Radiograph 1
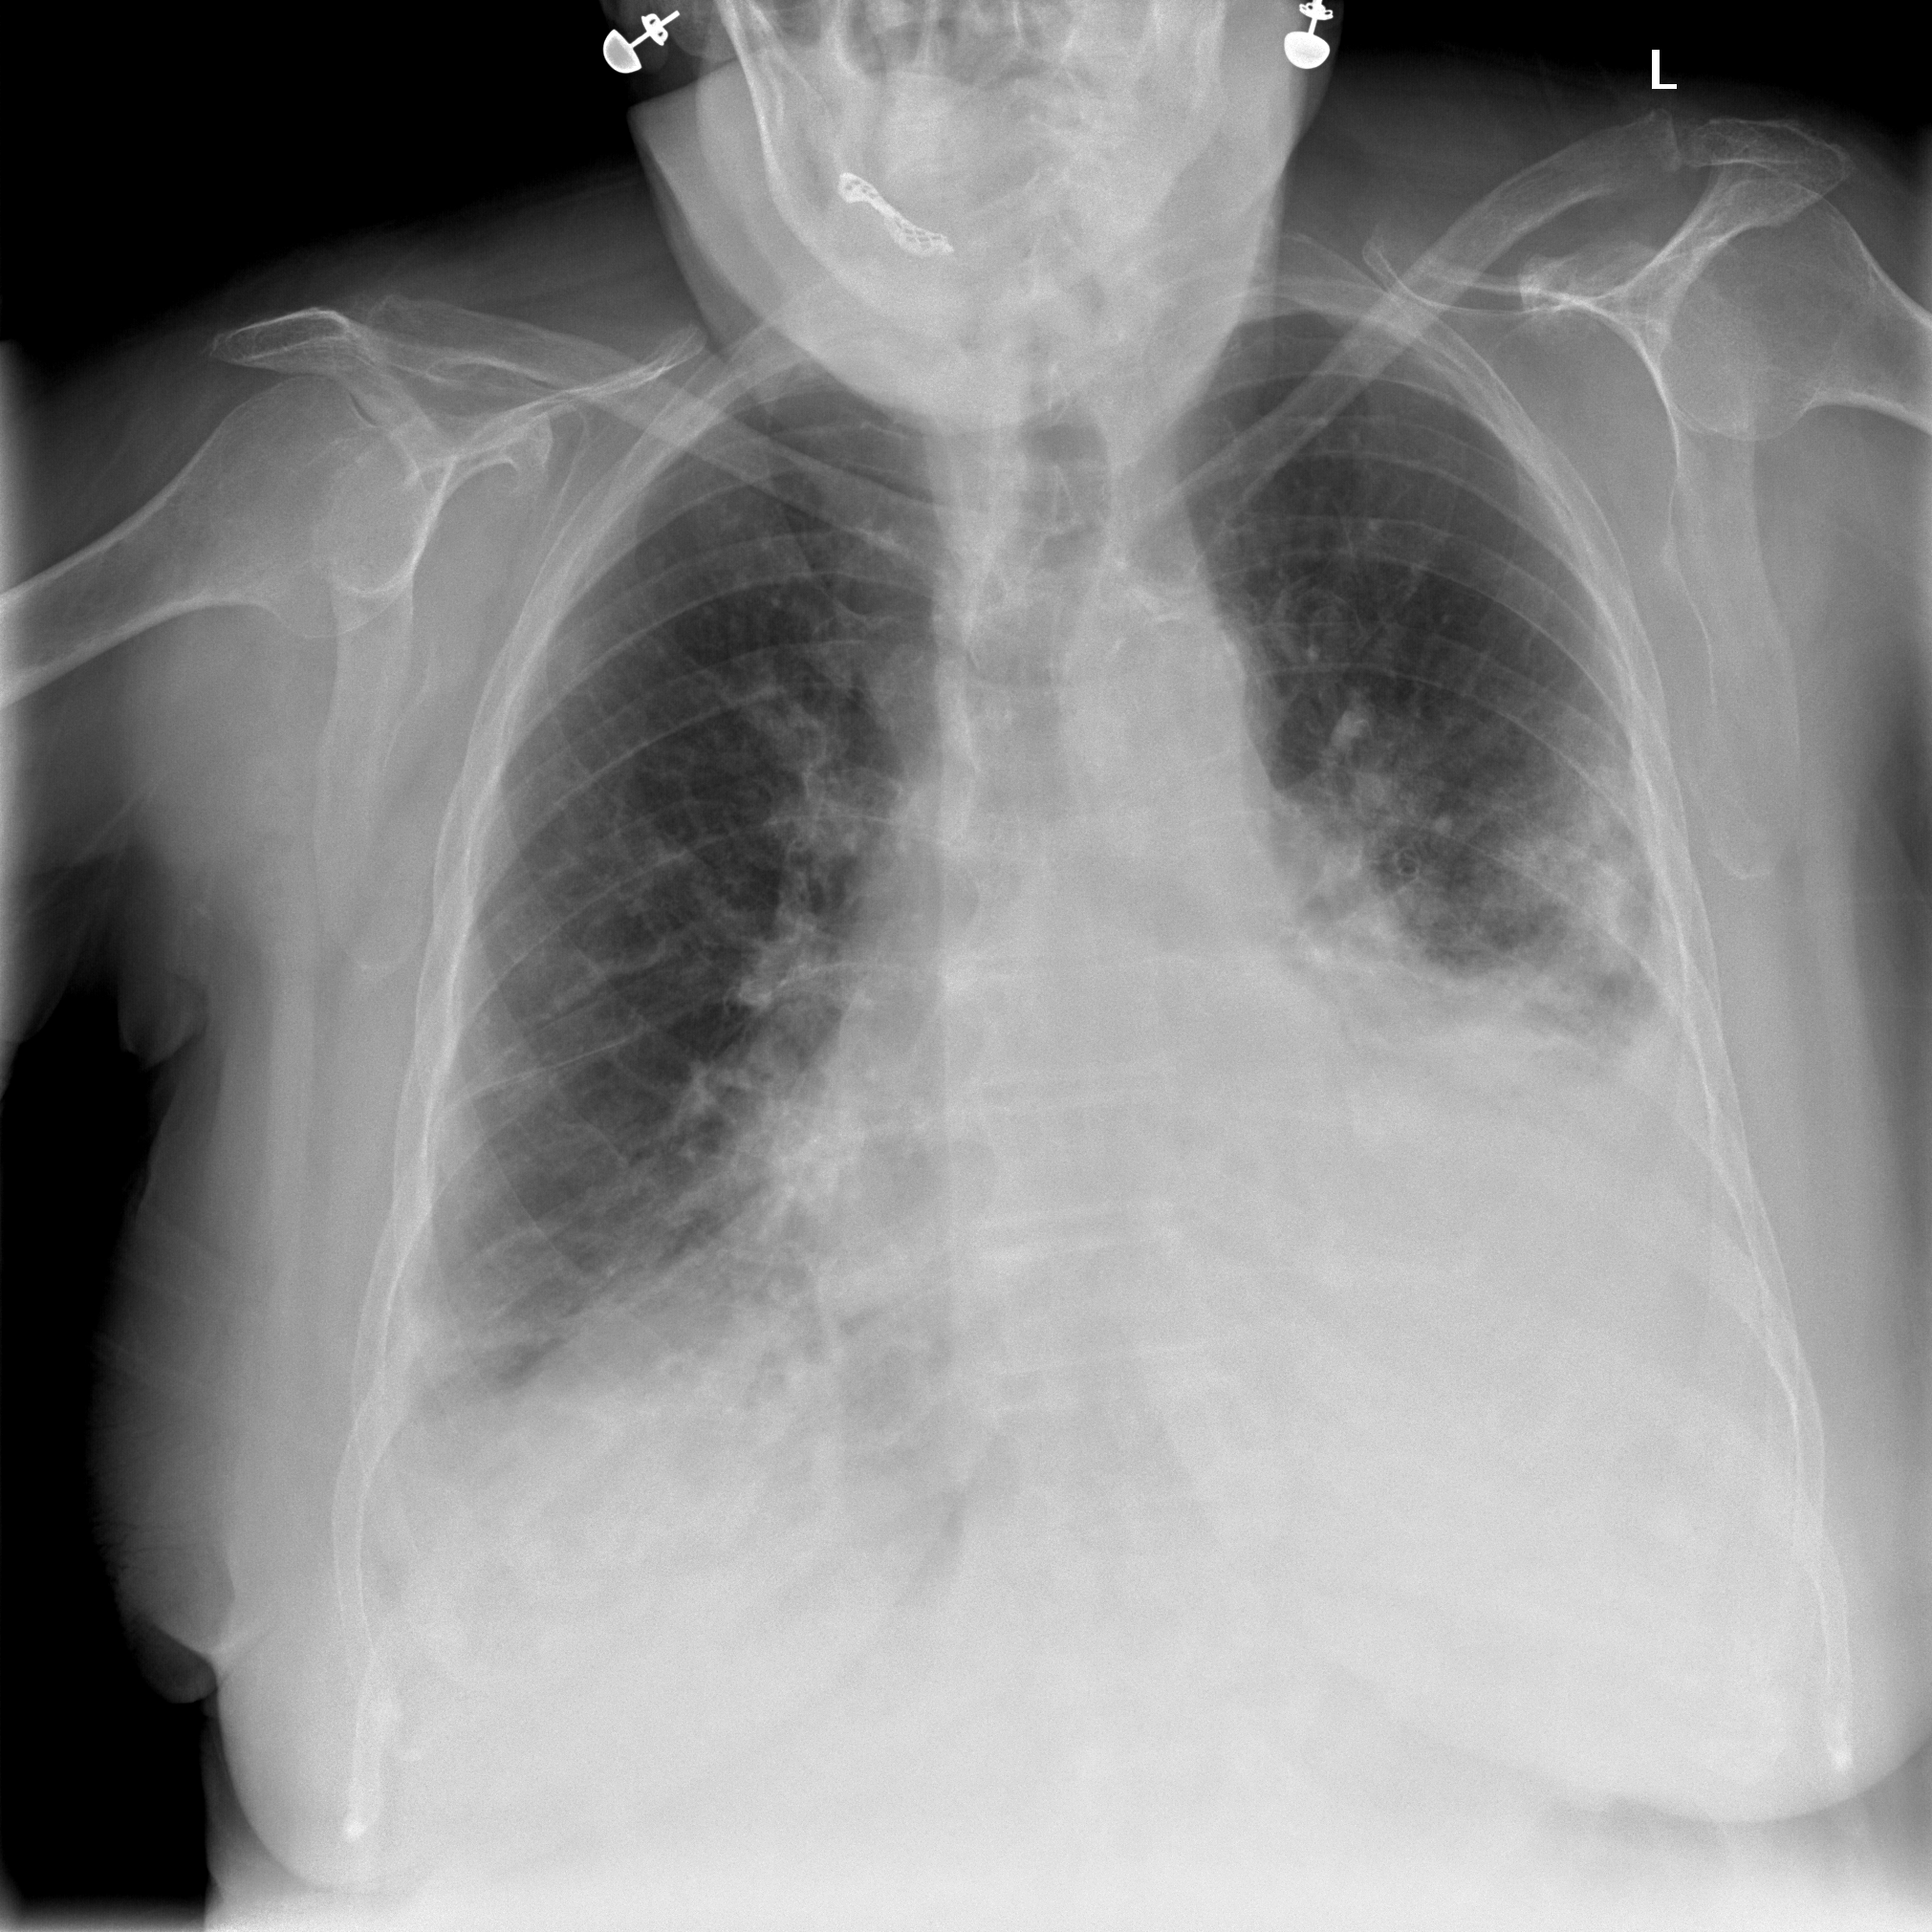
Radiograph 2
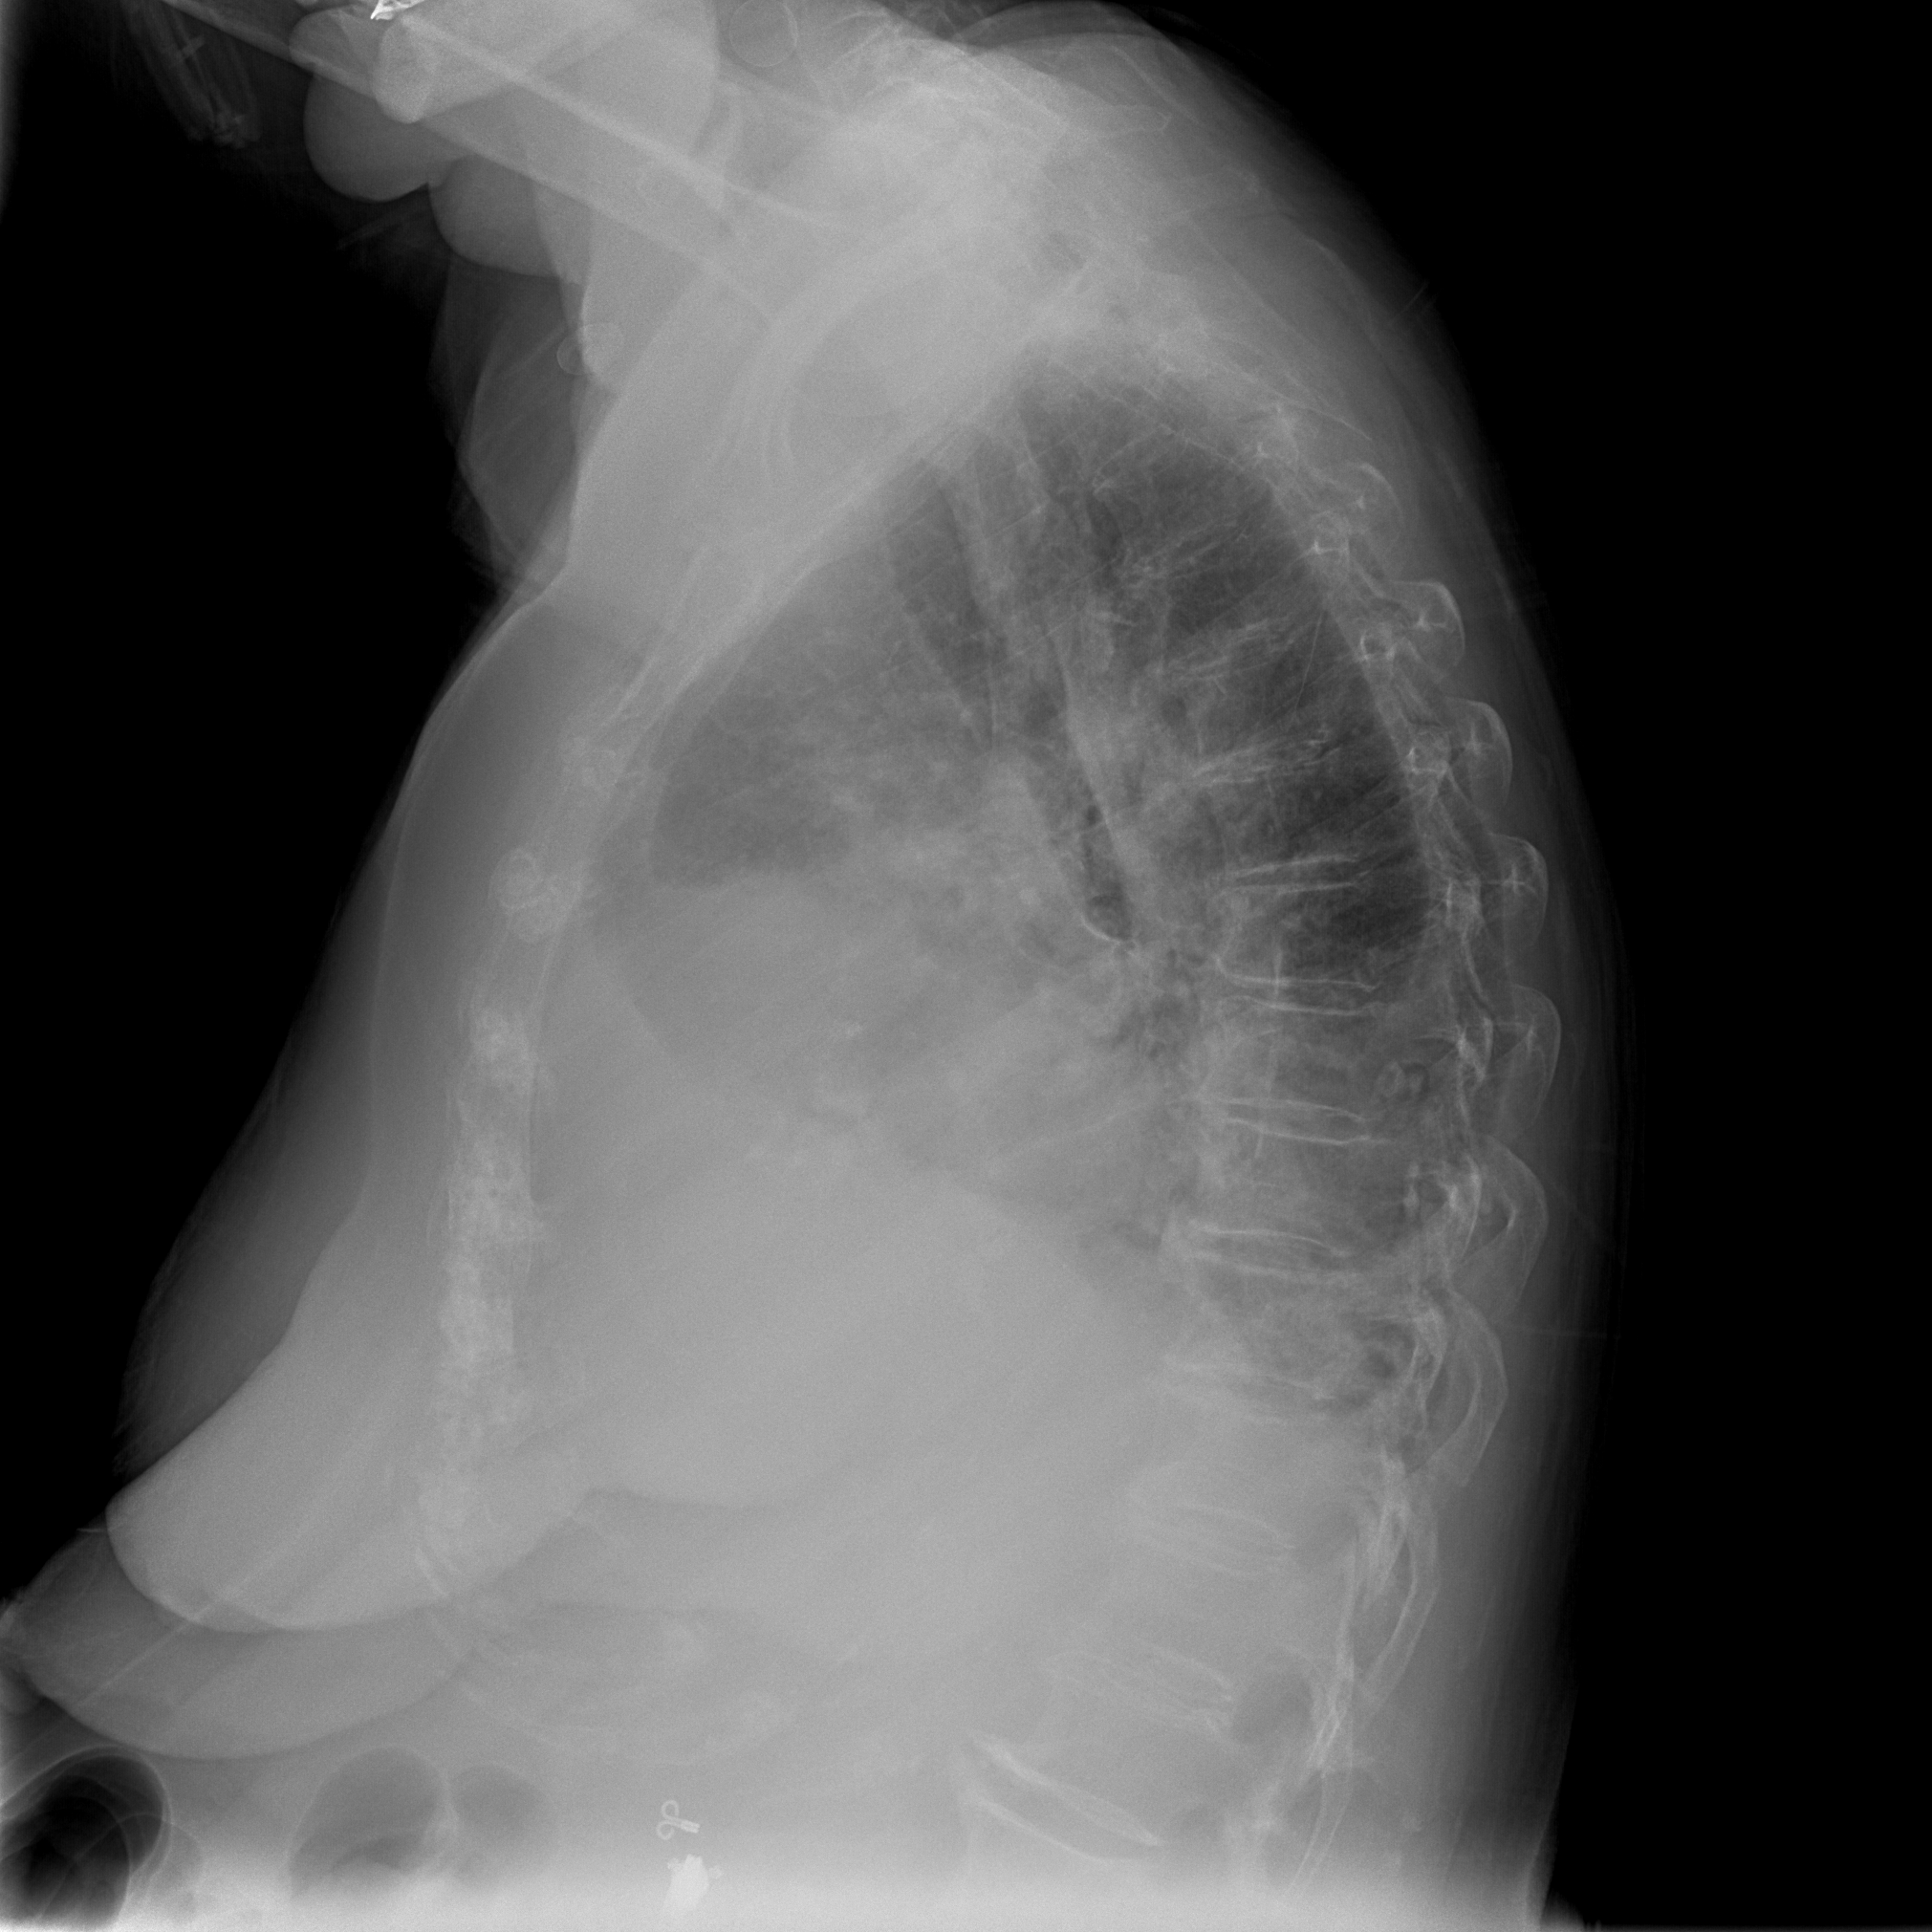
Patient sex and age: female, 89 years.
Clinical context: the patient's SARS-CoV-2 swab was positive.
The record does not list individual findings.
Two chest films of the same patient: lateral (Radiograph 2).
The examination was labelled abnormal.